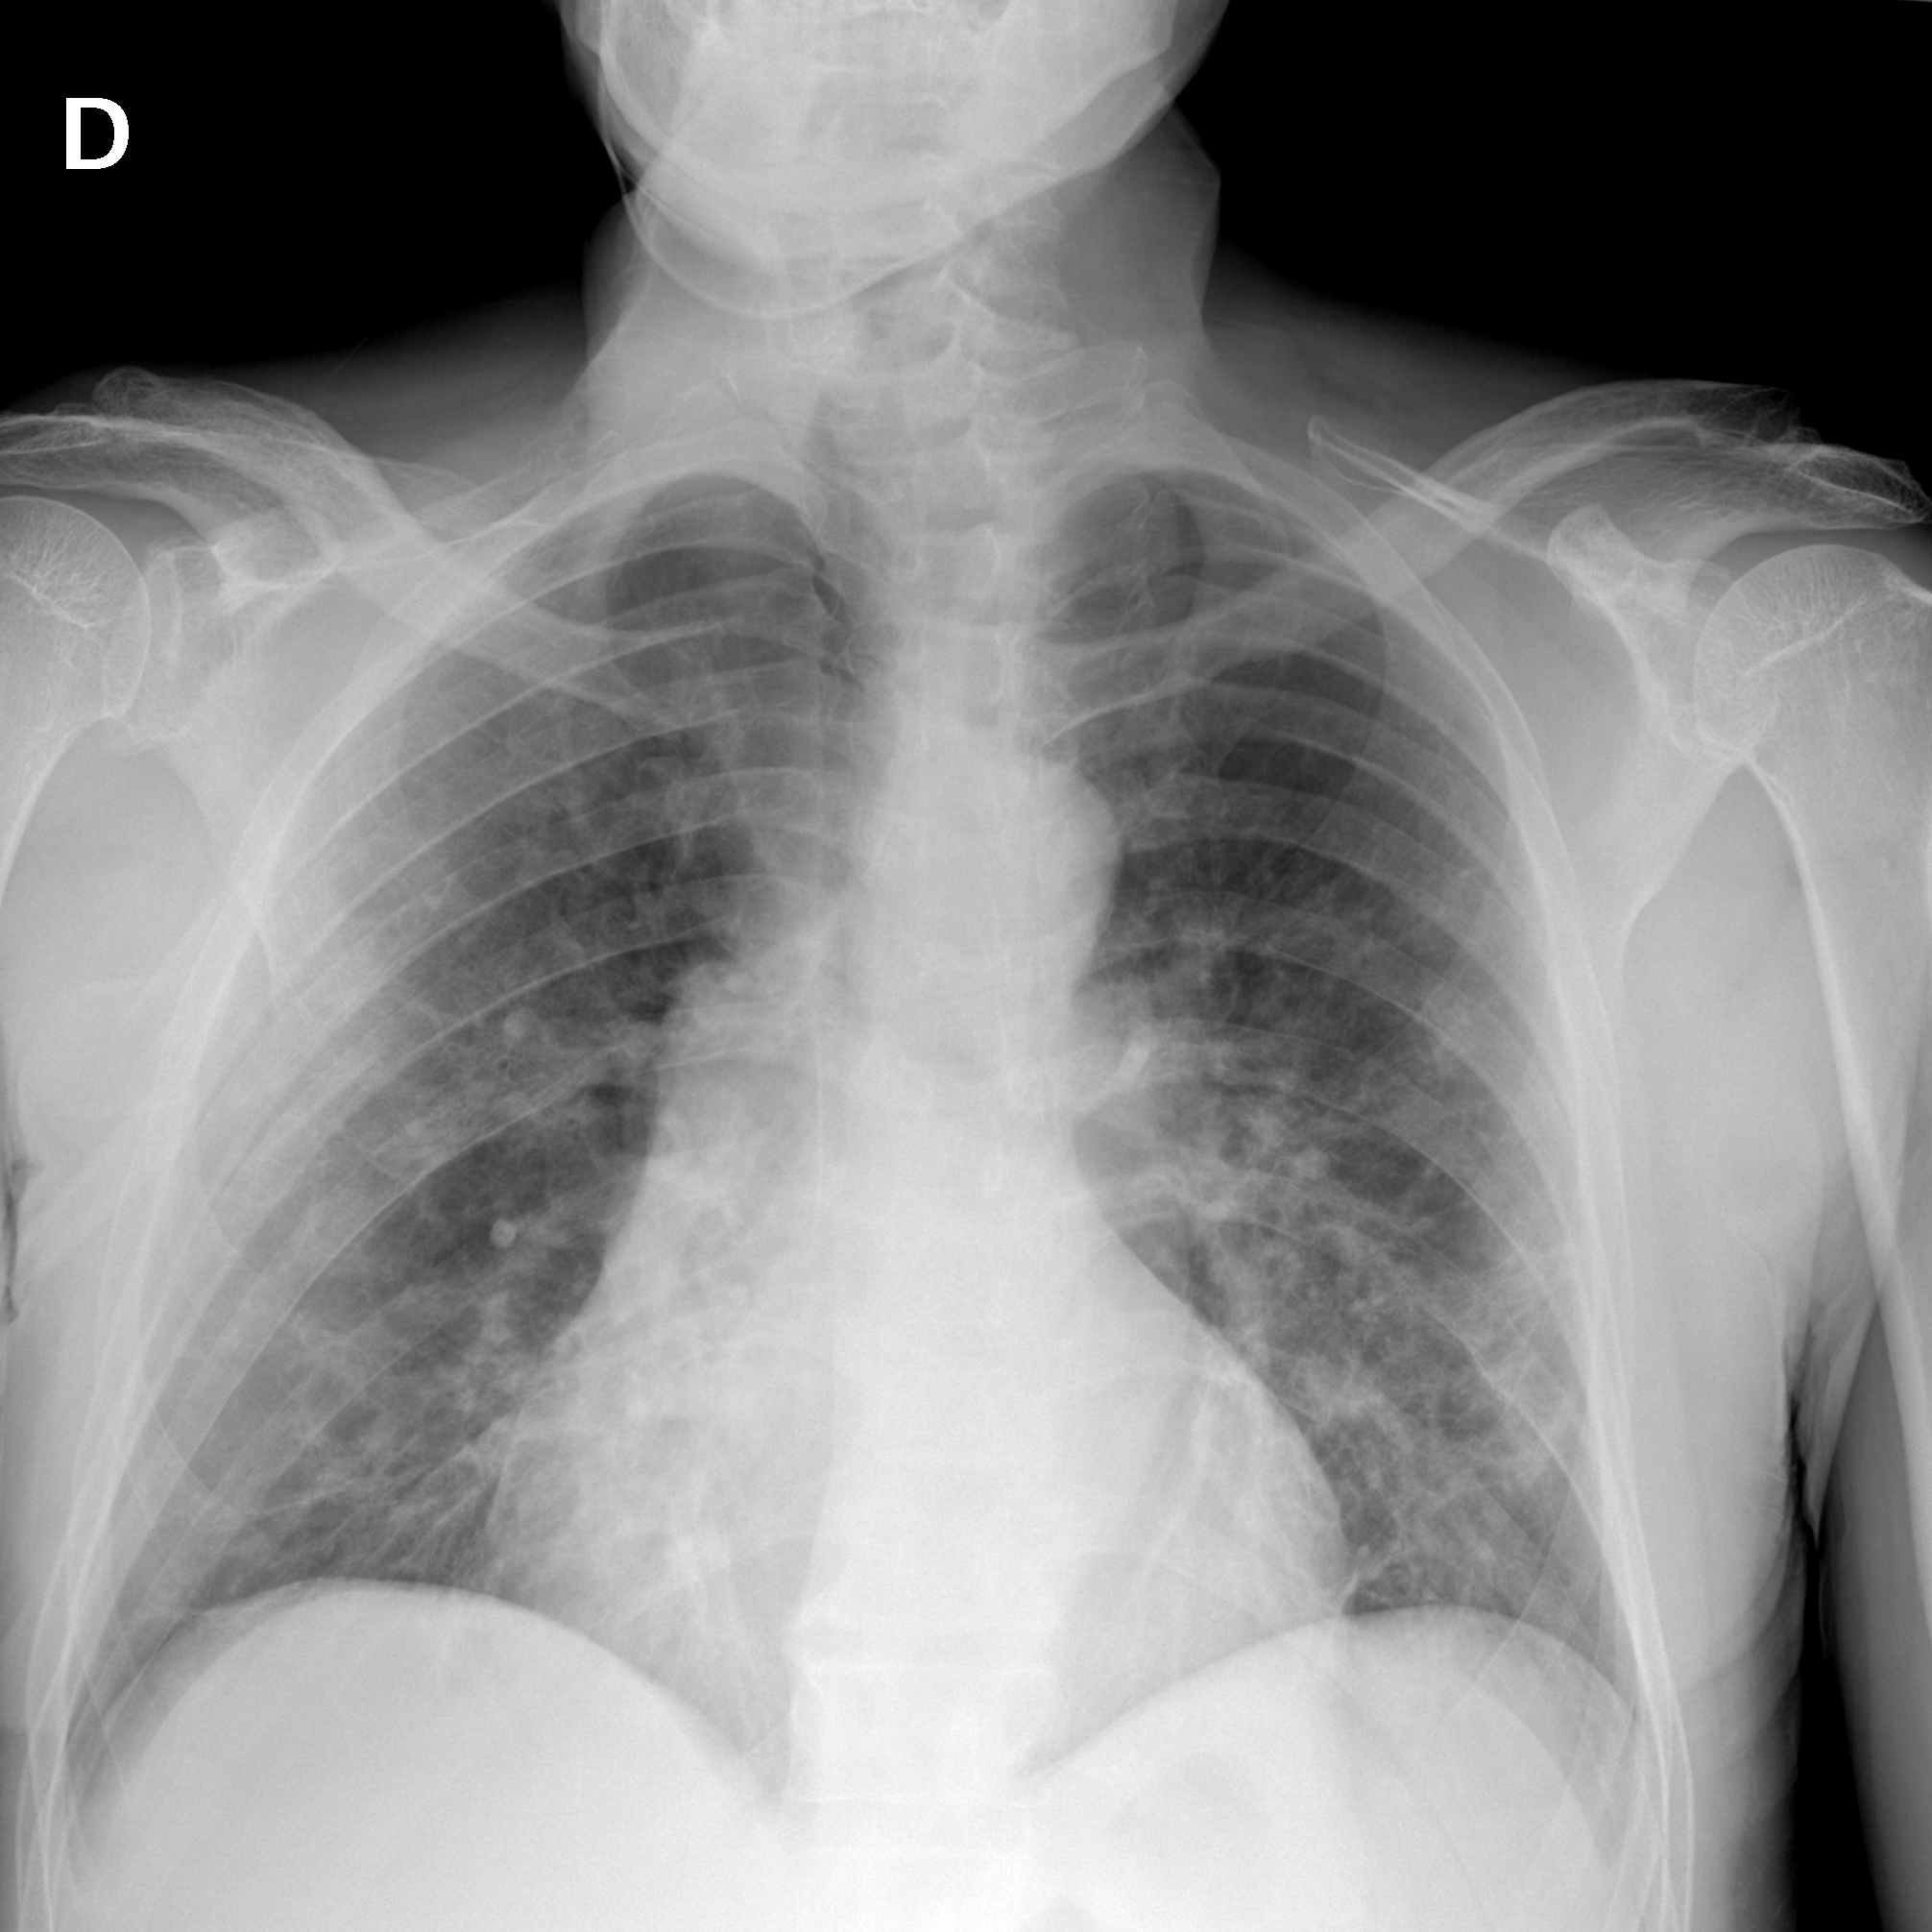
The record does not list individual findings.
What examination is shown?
This is a chest radiograph in the AP projection.
Laboratory testing of a nasopharyngeal swab was positive for SARS-CoV-2.